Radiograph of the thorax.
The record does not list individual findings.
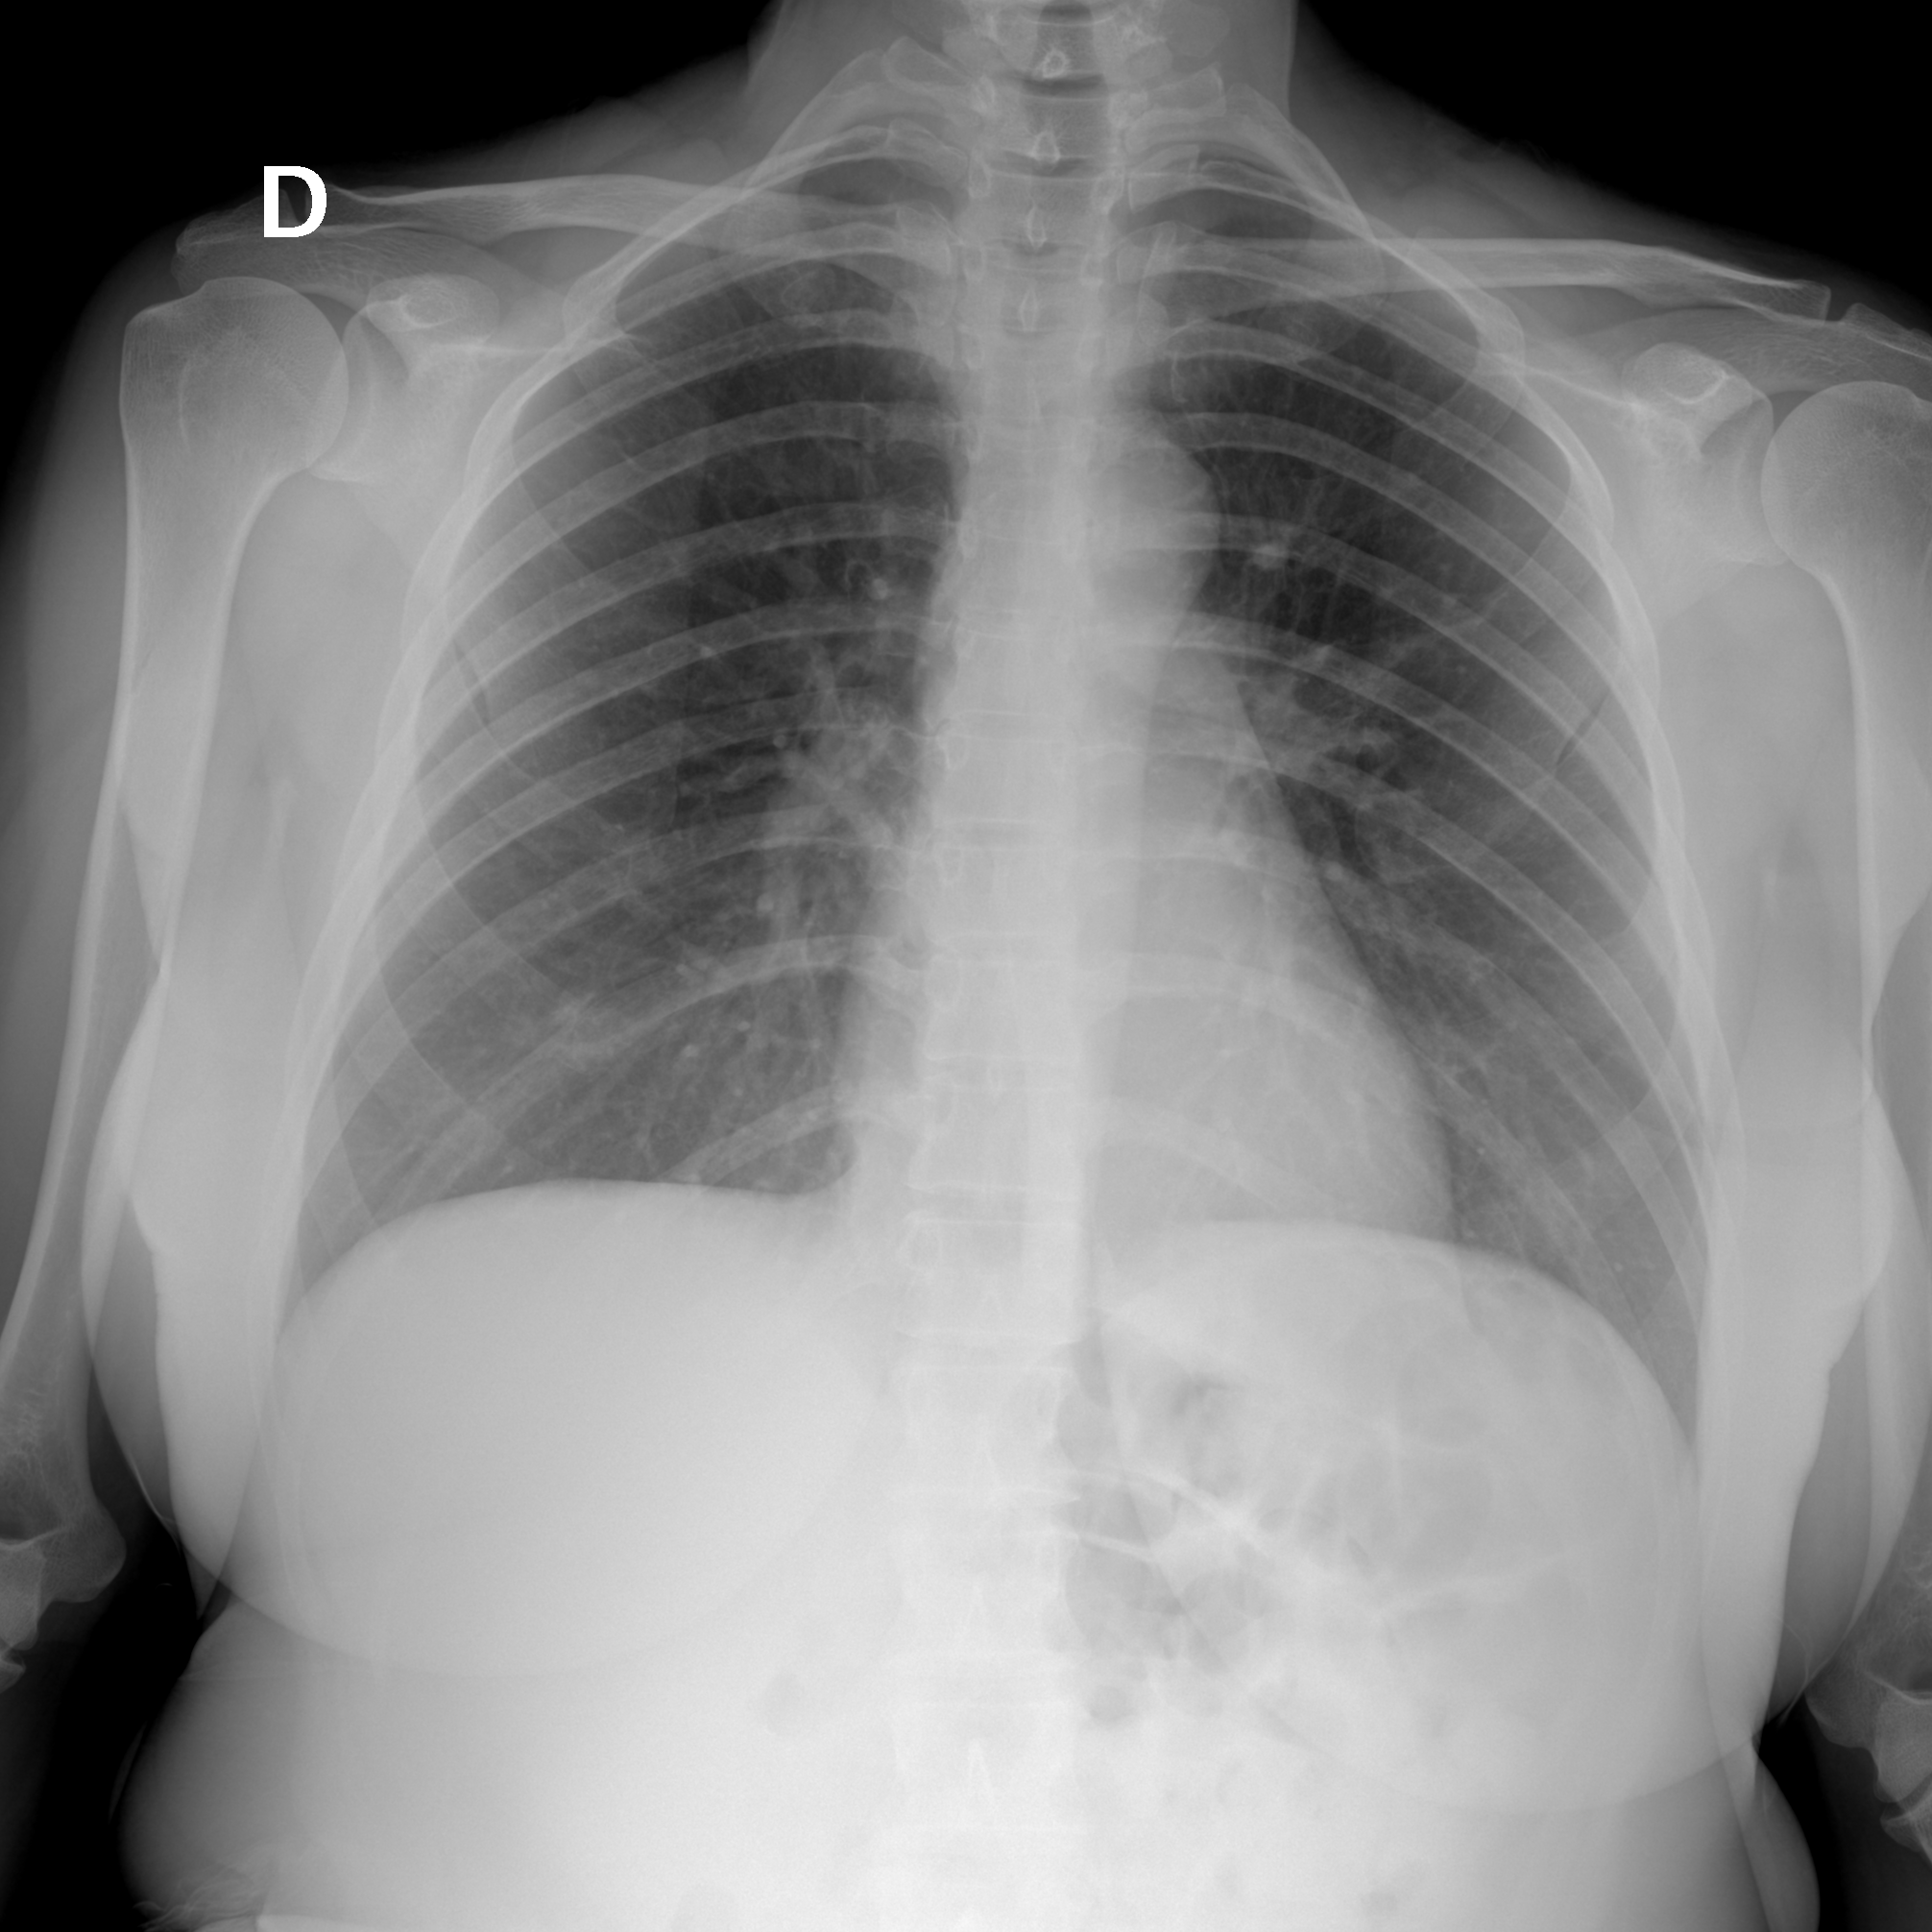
COVID-19 swab: positive